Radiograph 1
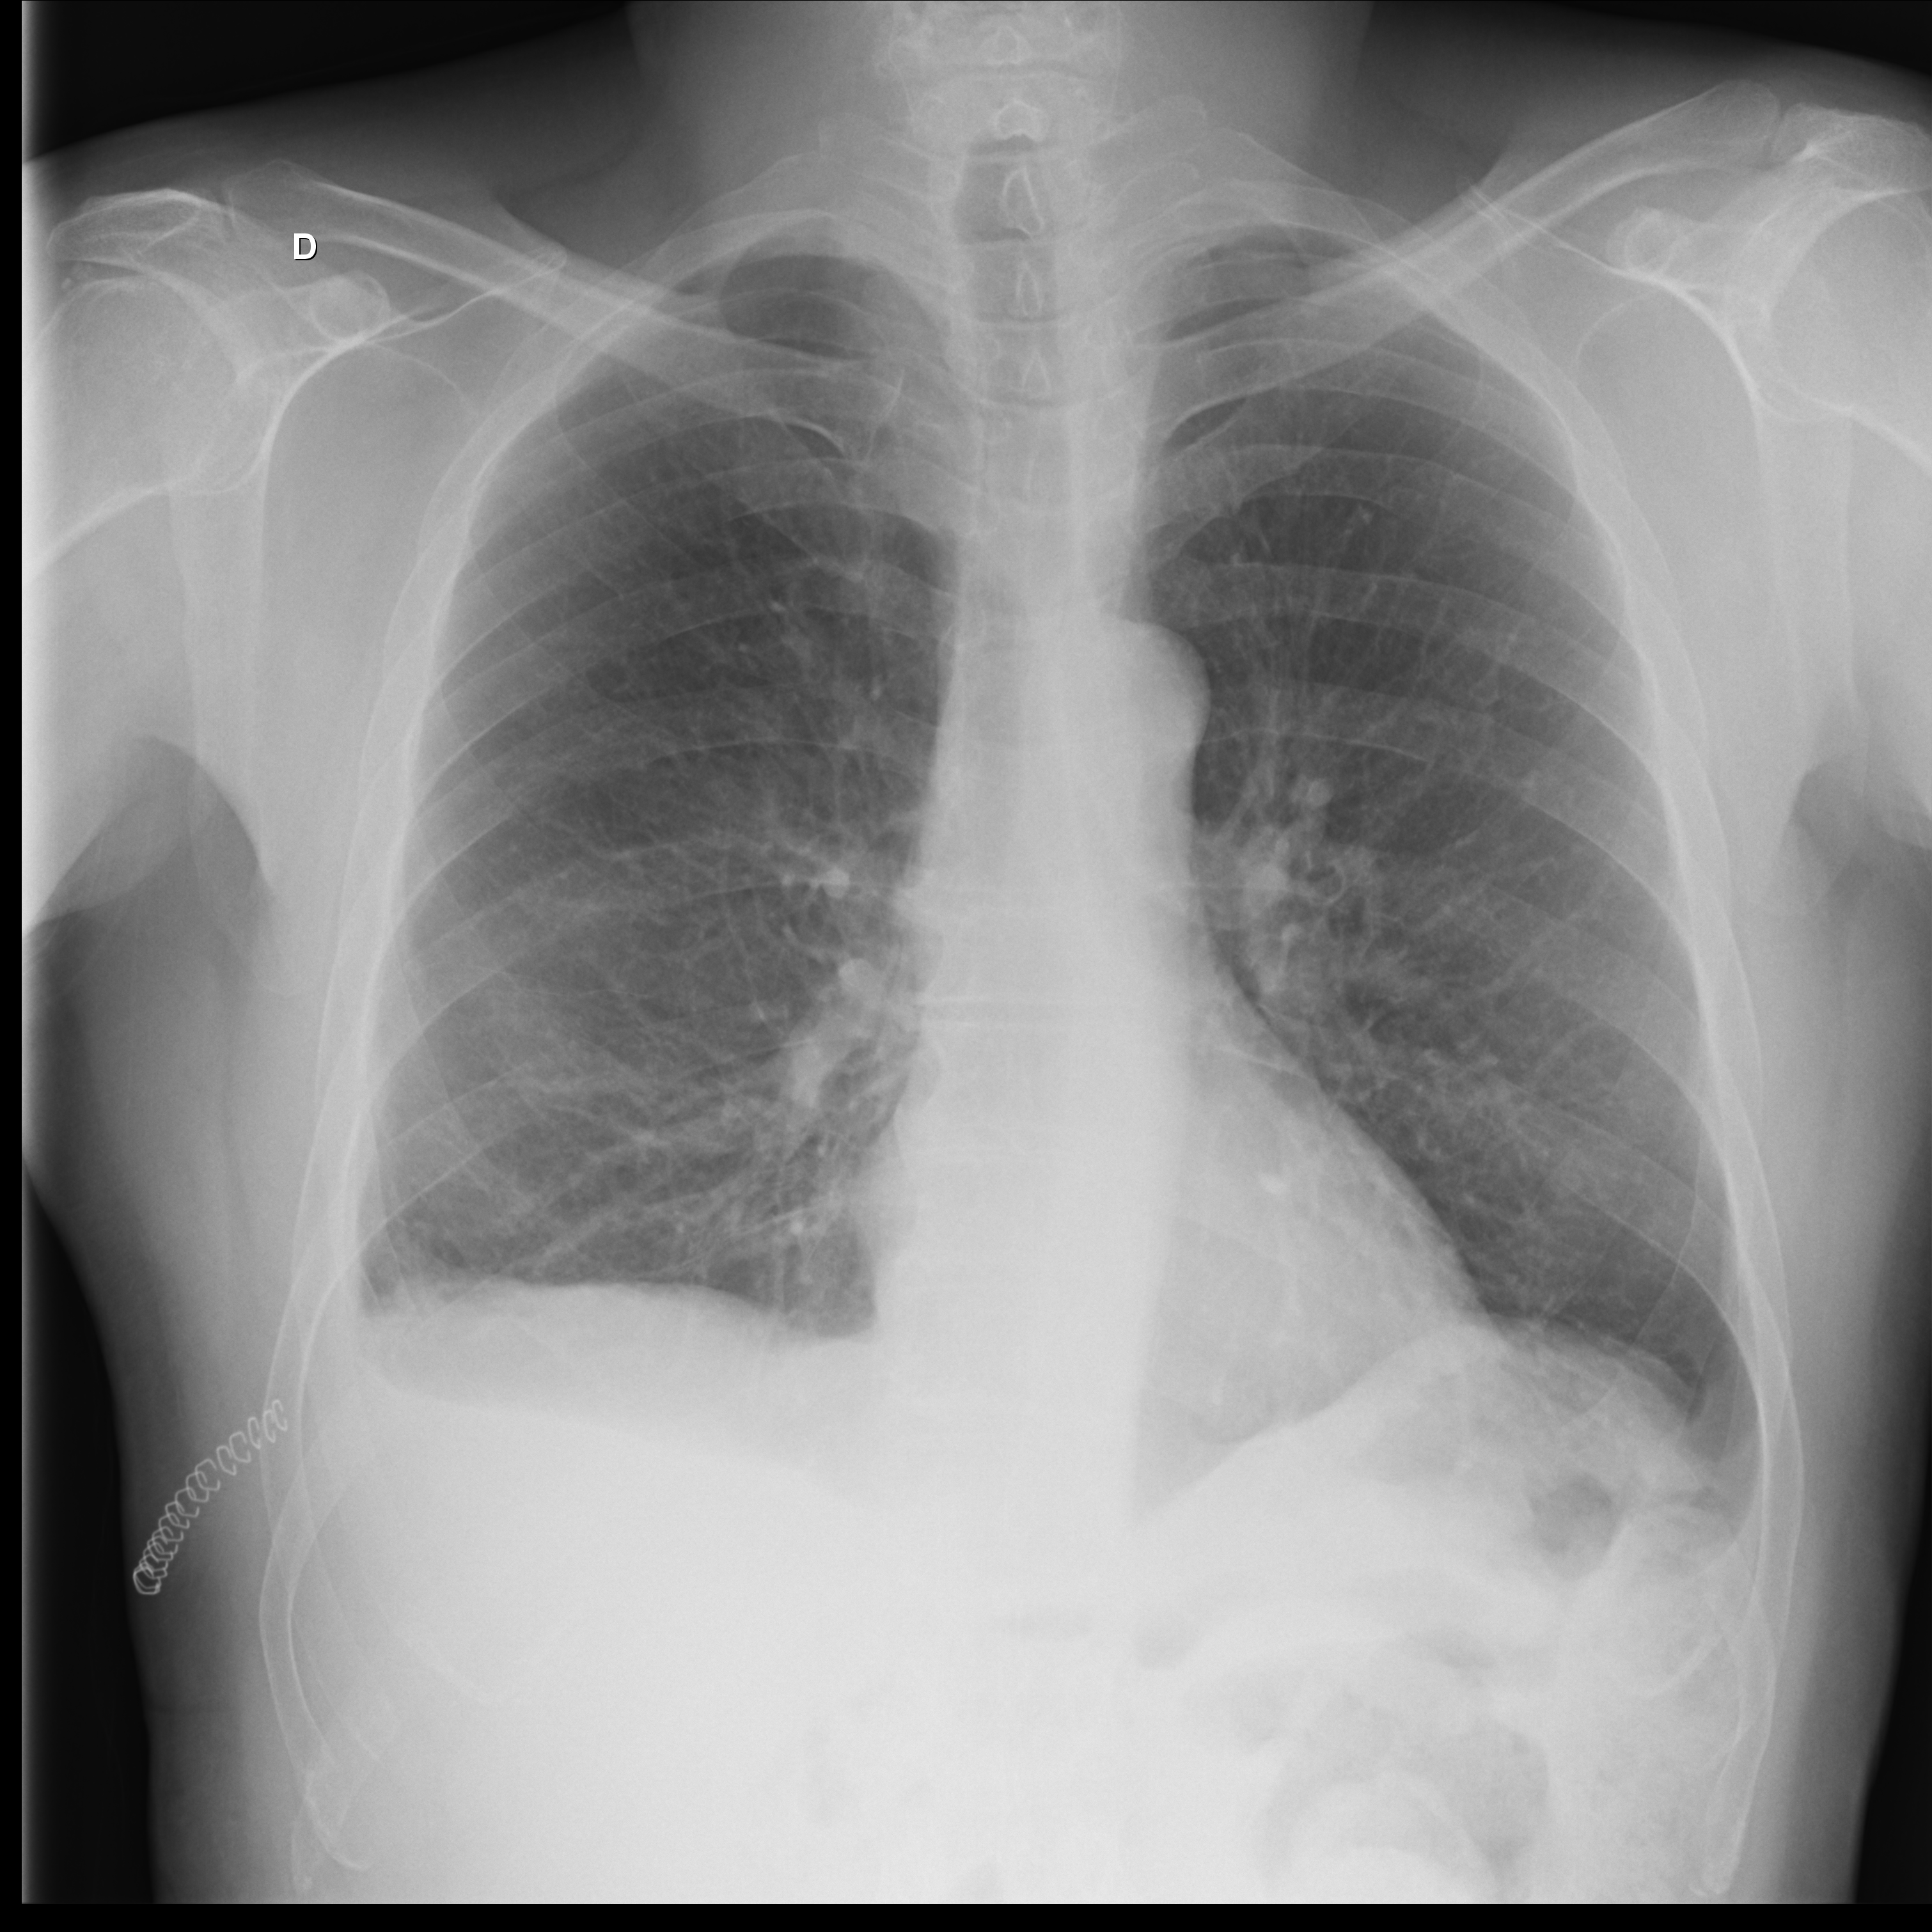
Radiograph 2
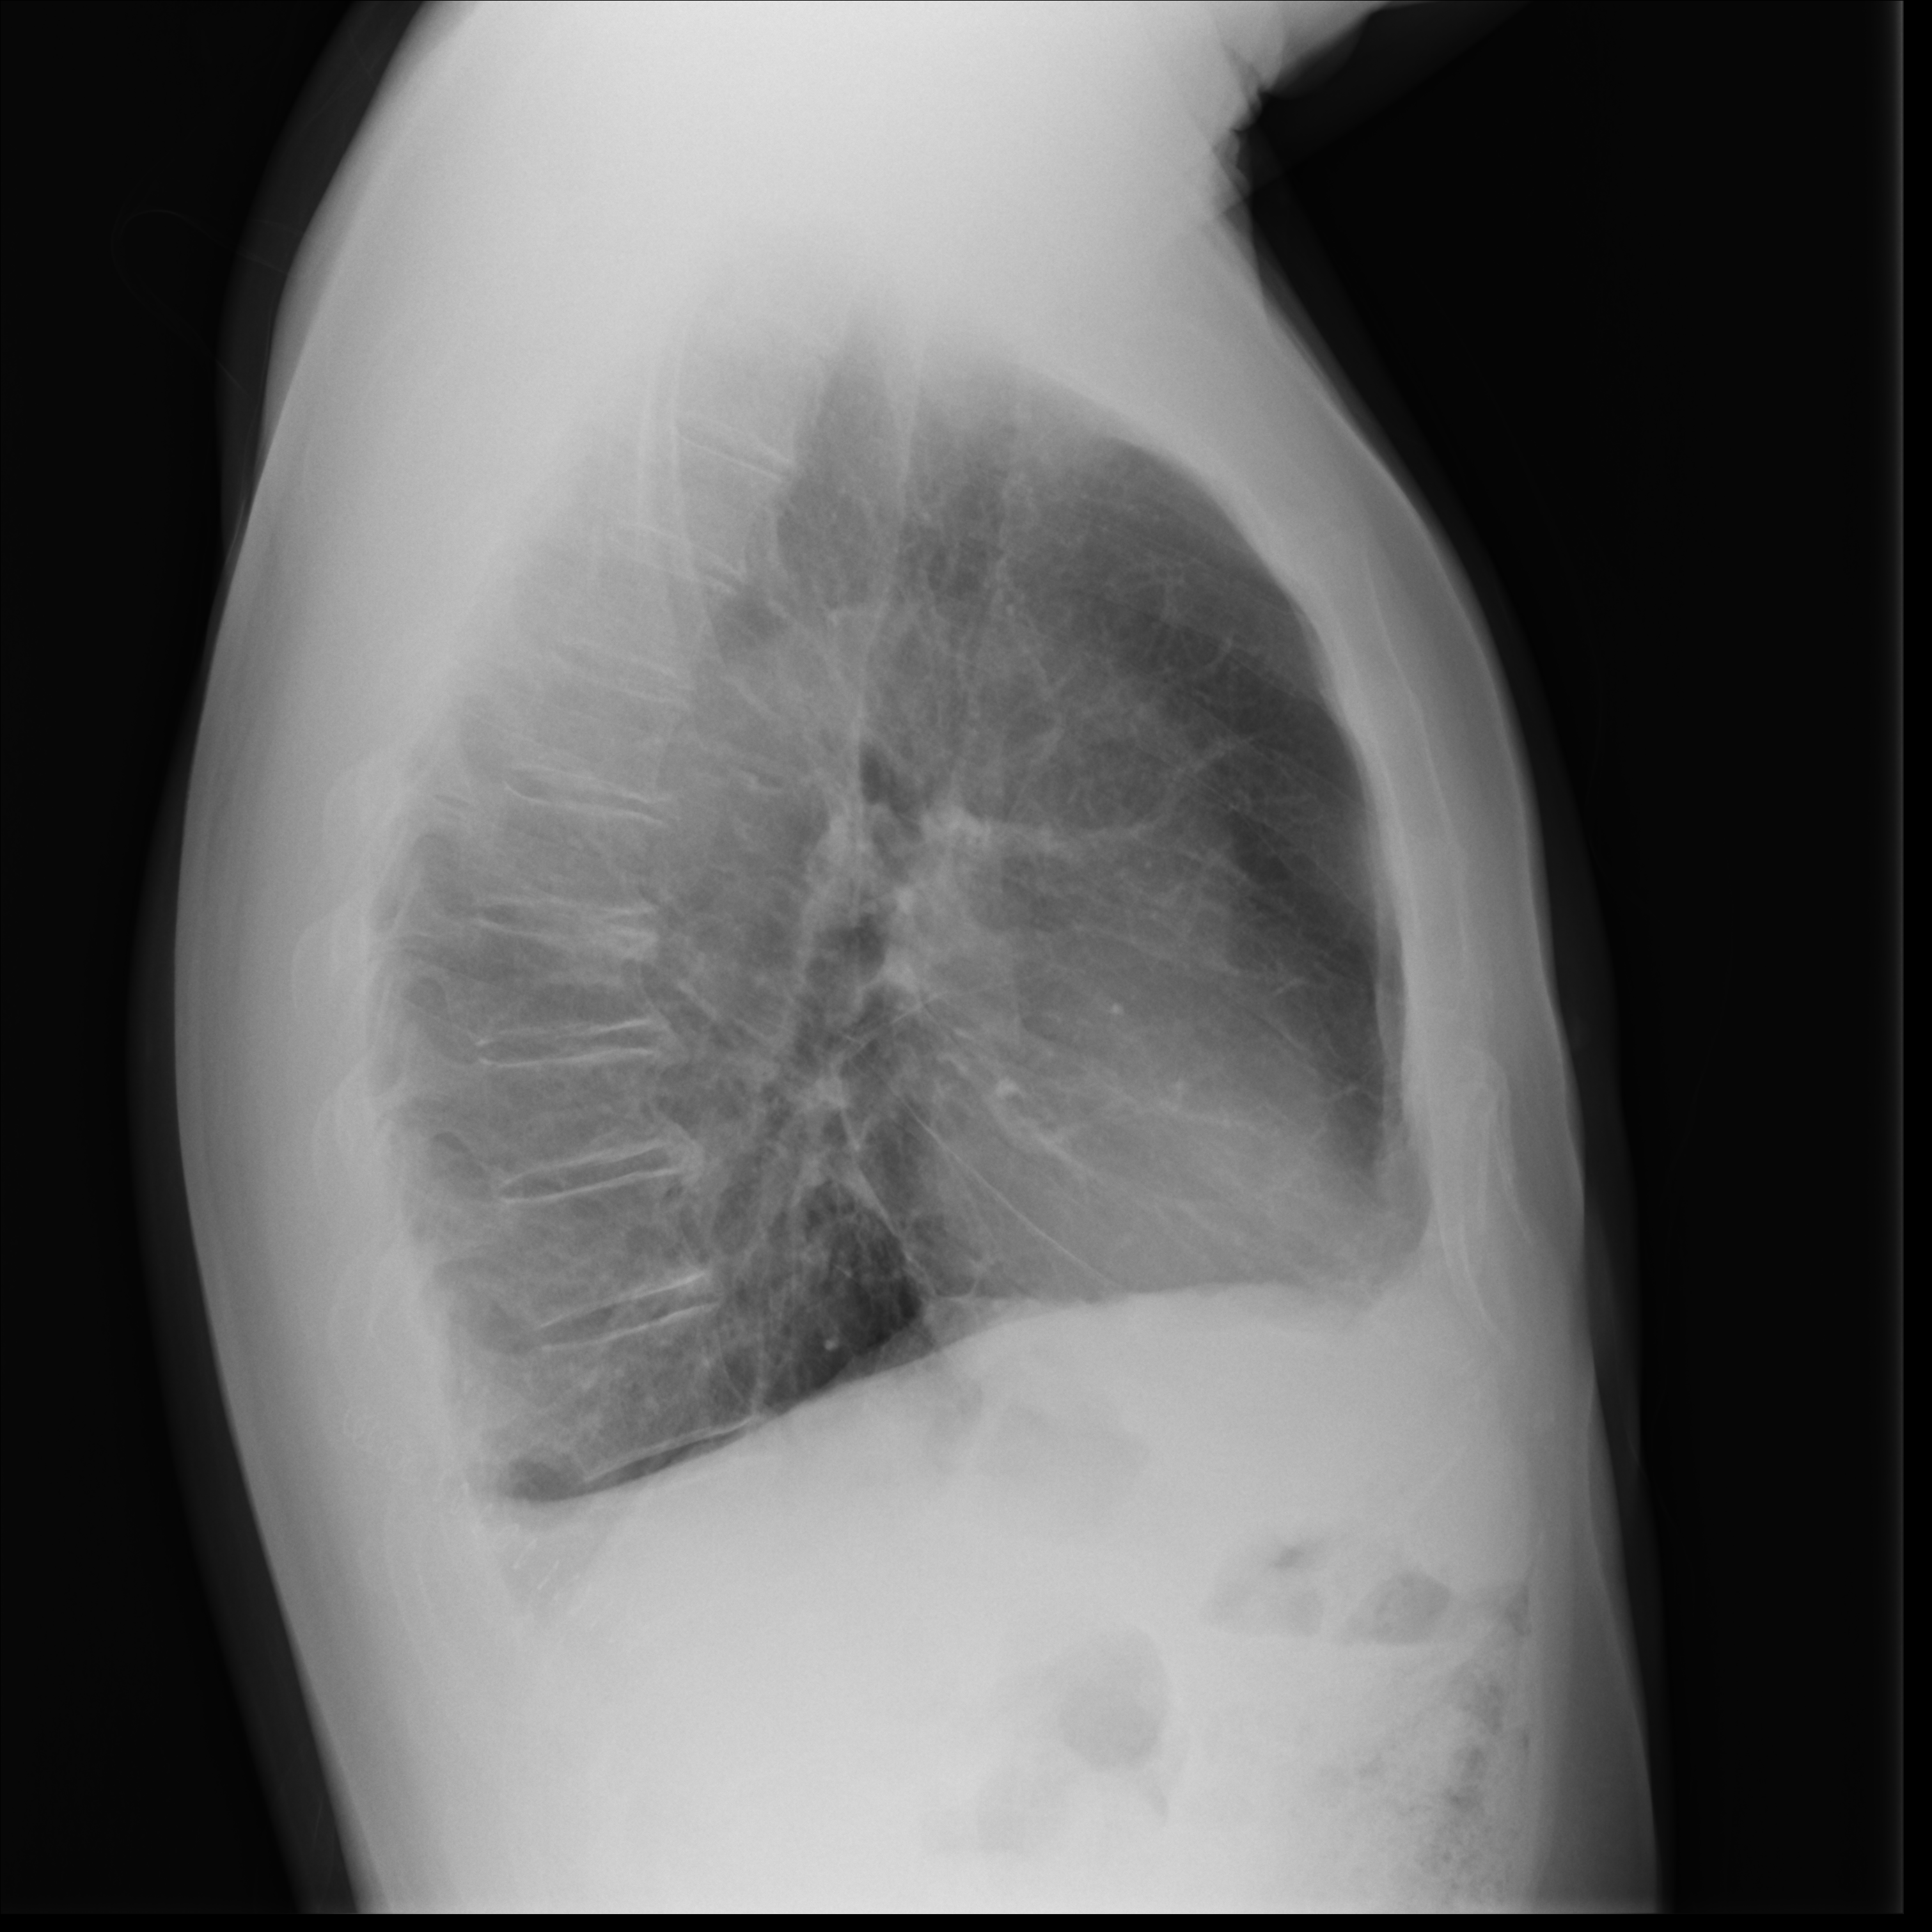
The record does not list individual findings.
Examination: CXR
Projection: PA (Radiograph 1), lateral (Radiograph 2)
COVID-19 swab: negative (virus not detected)
Recorded assessment: abnormal finding present